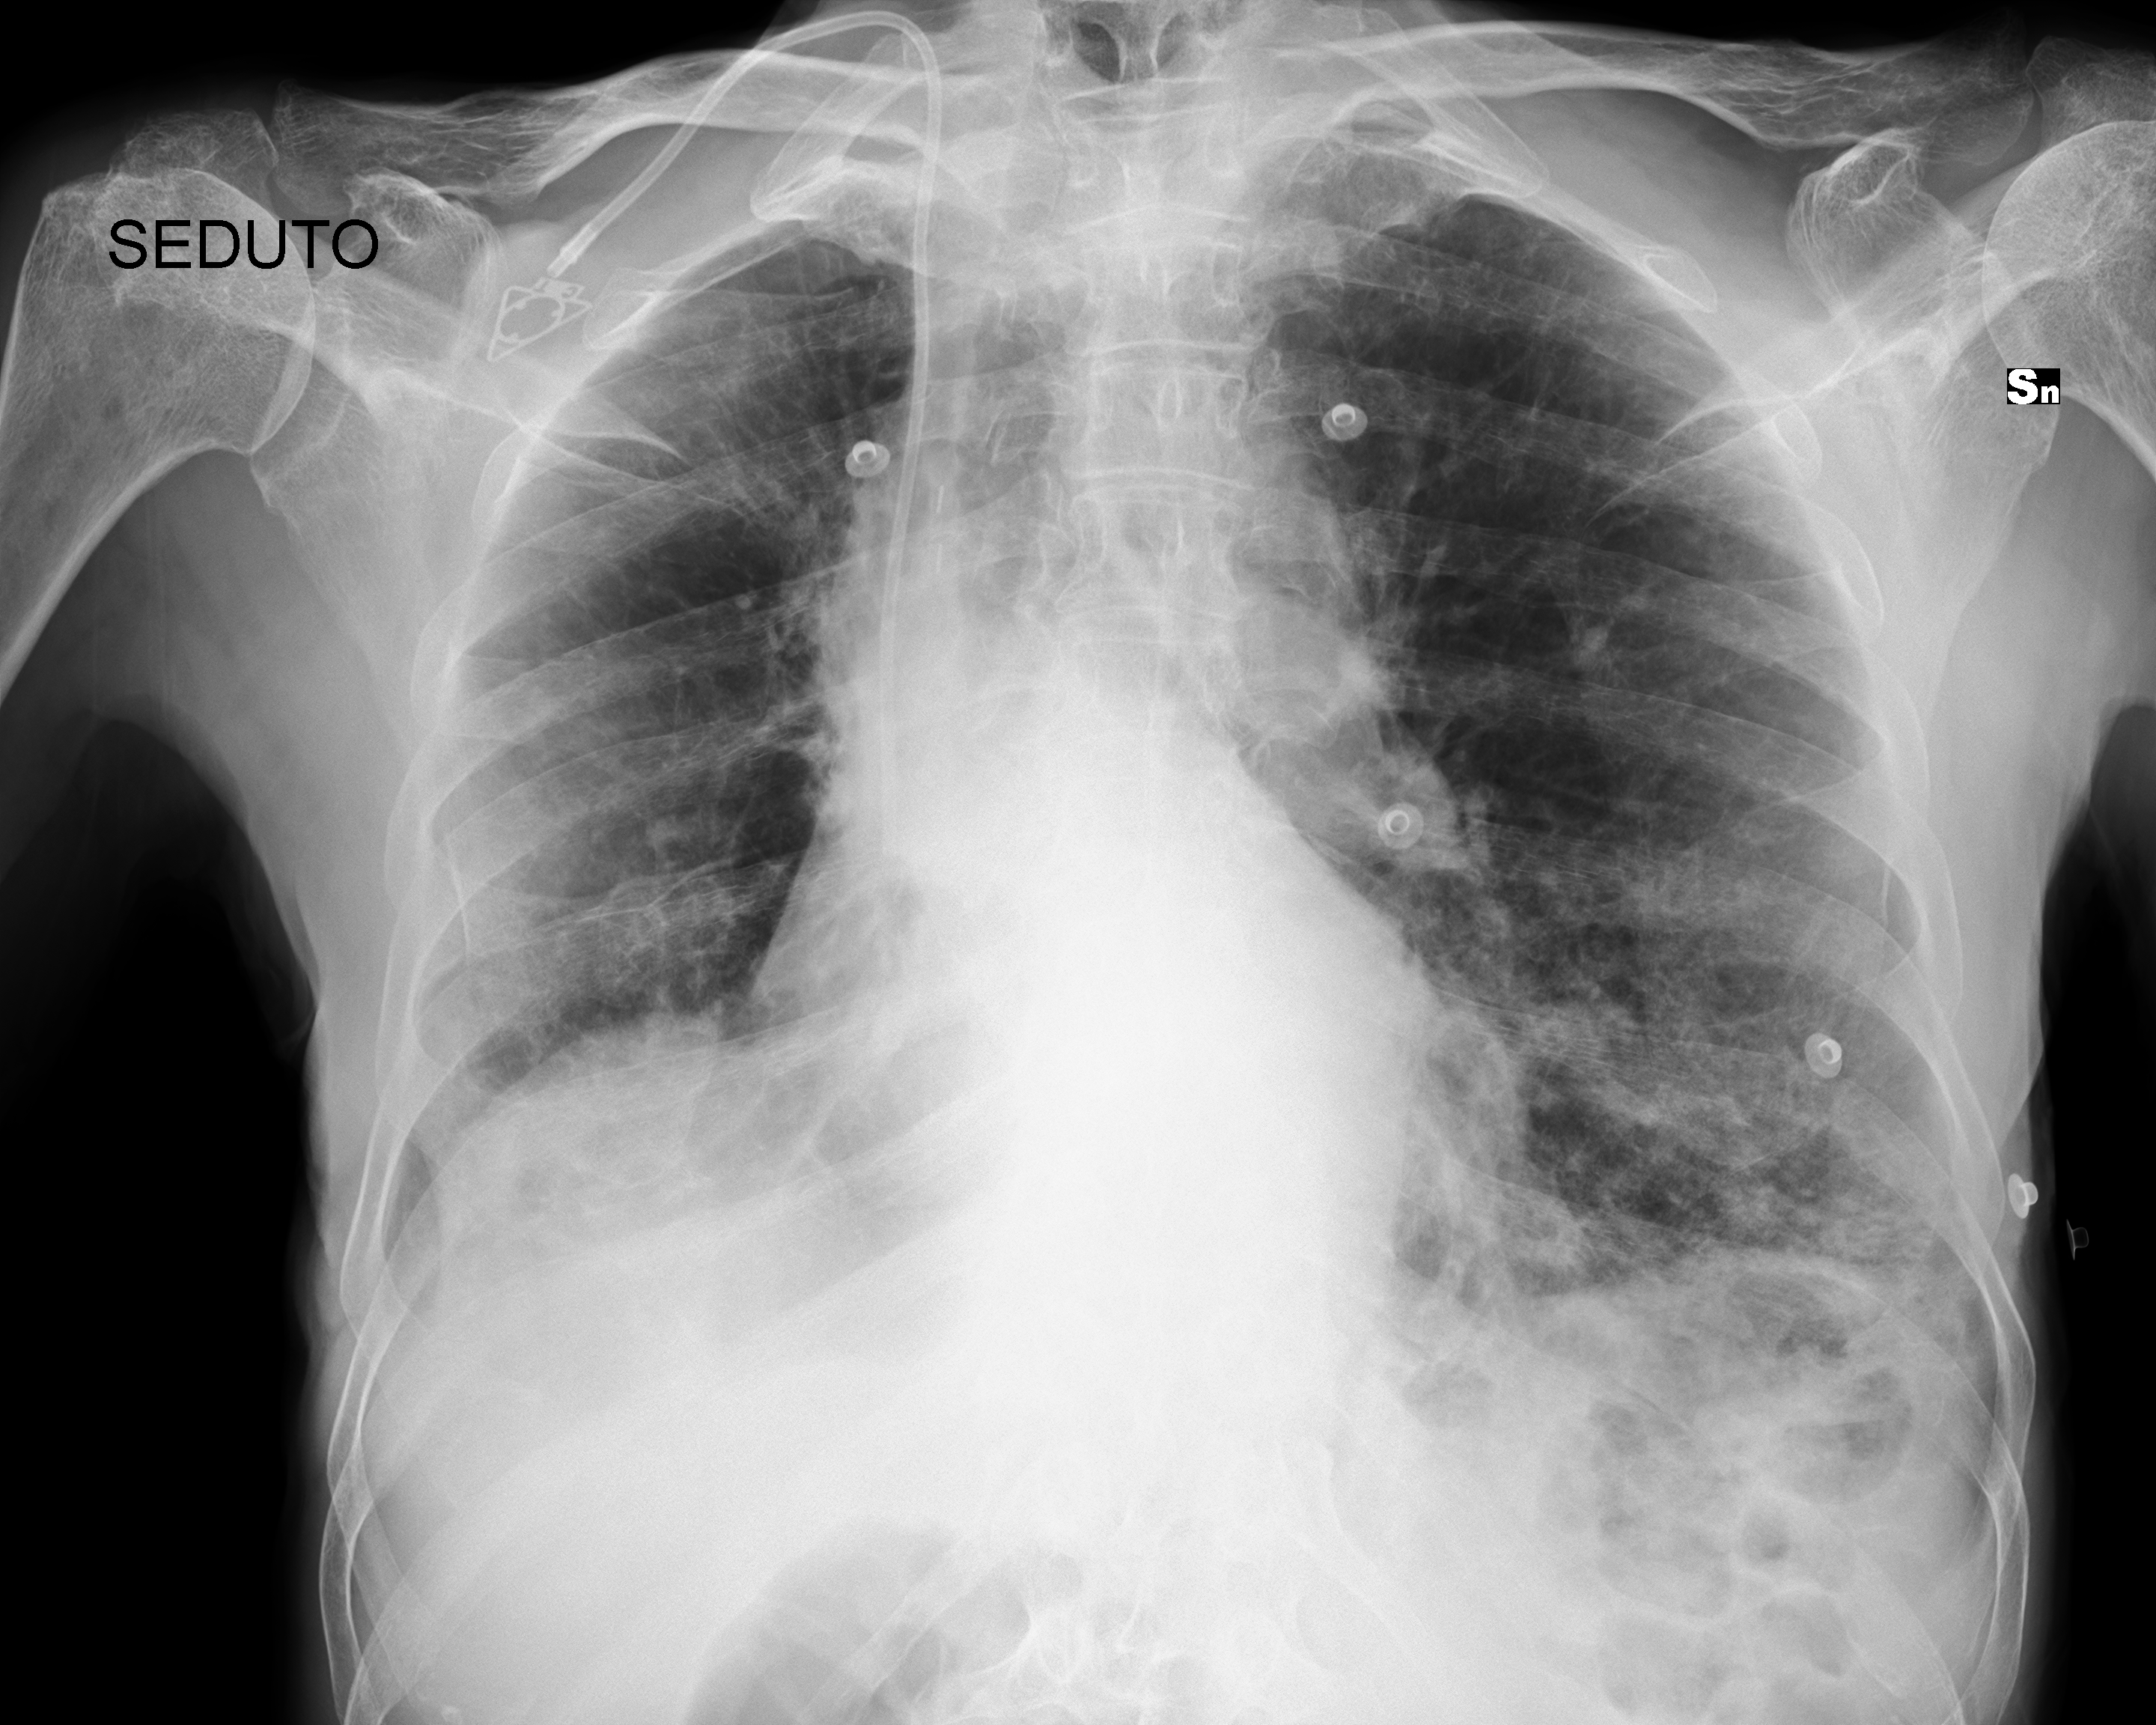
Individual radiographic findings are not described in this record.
This is a radiograph of the chest.
COVID-19 swab result:
Positive.